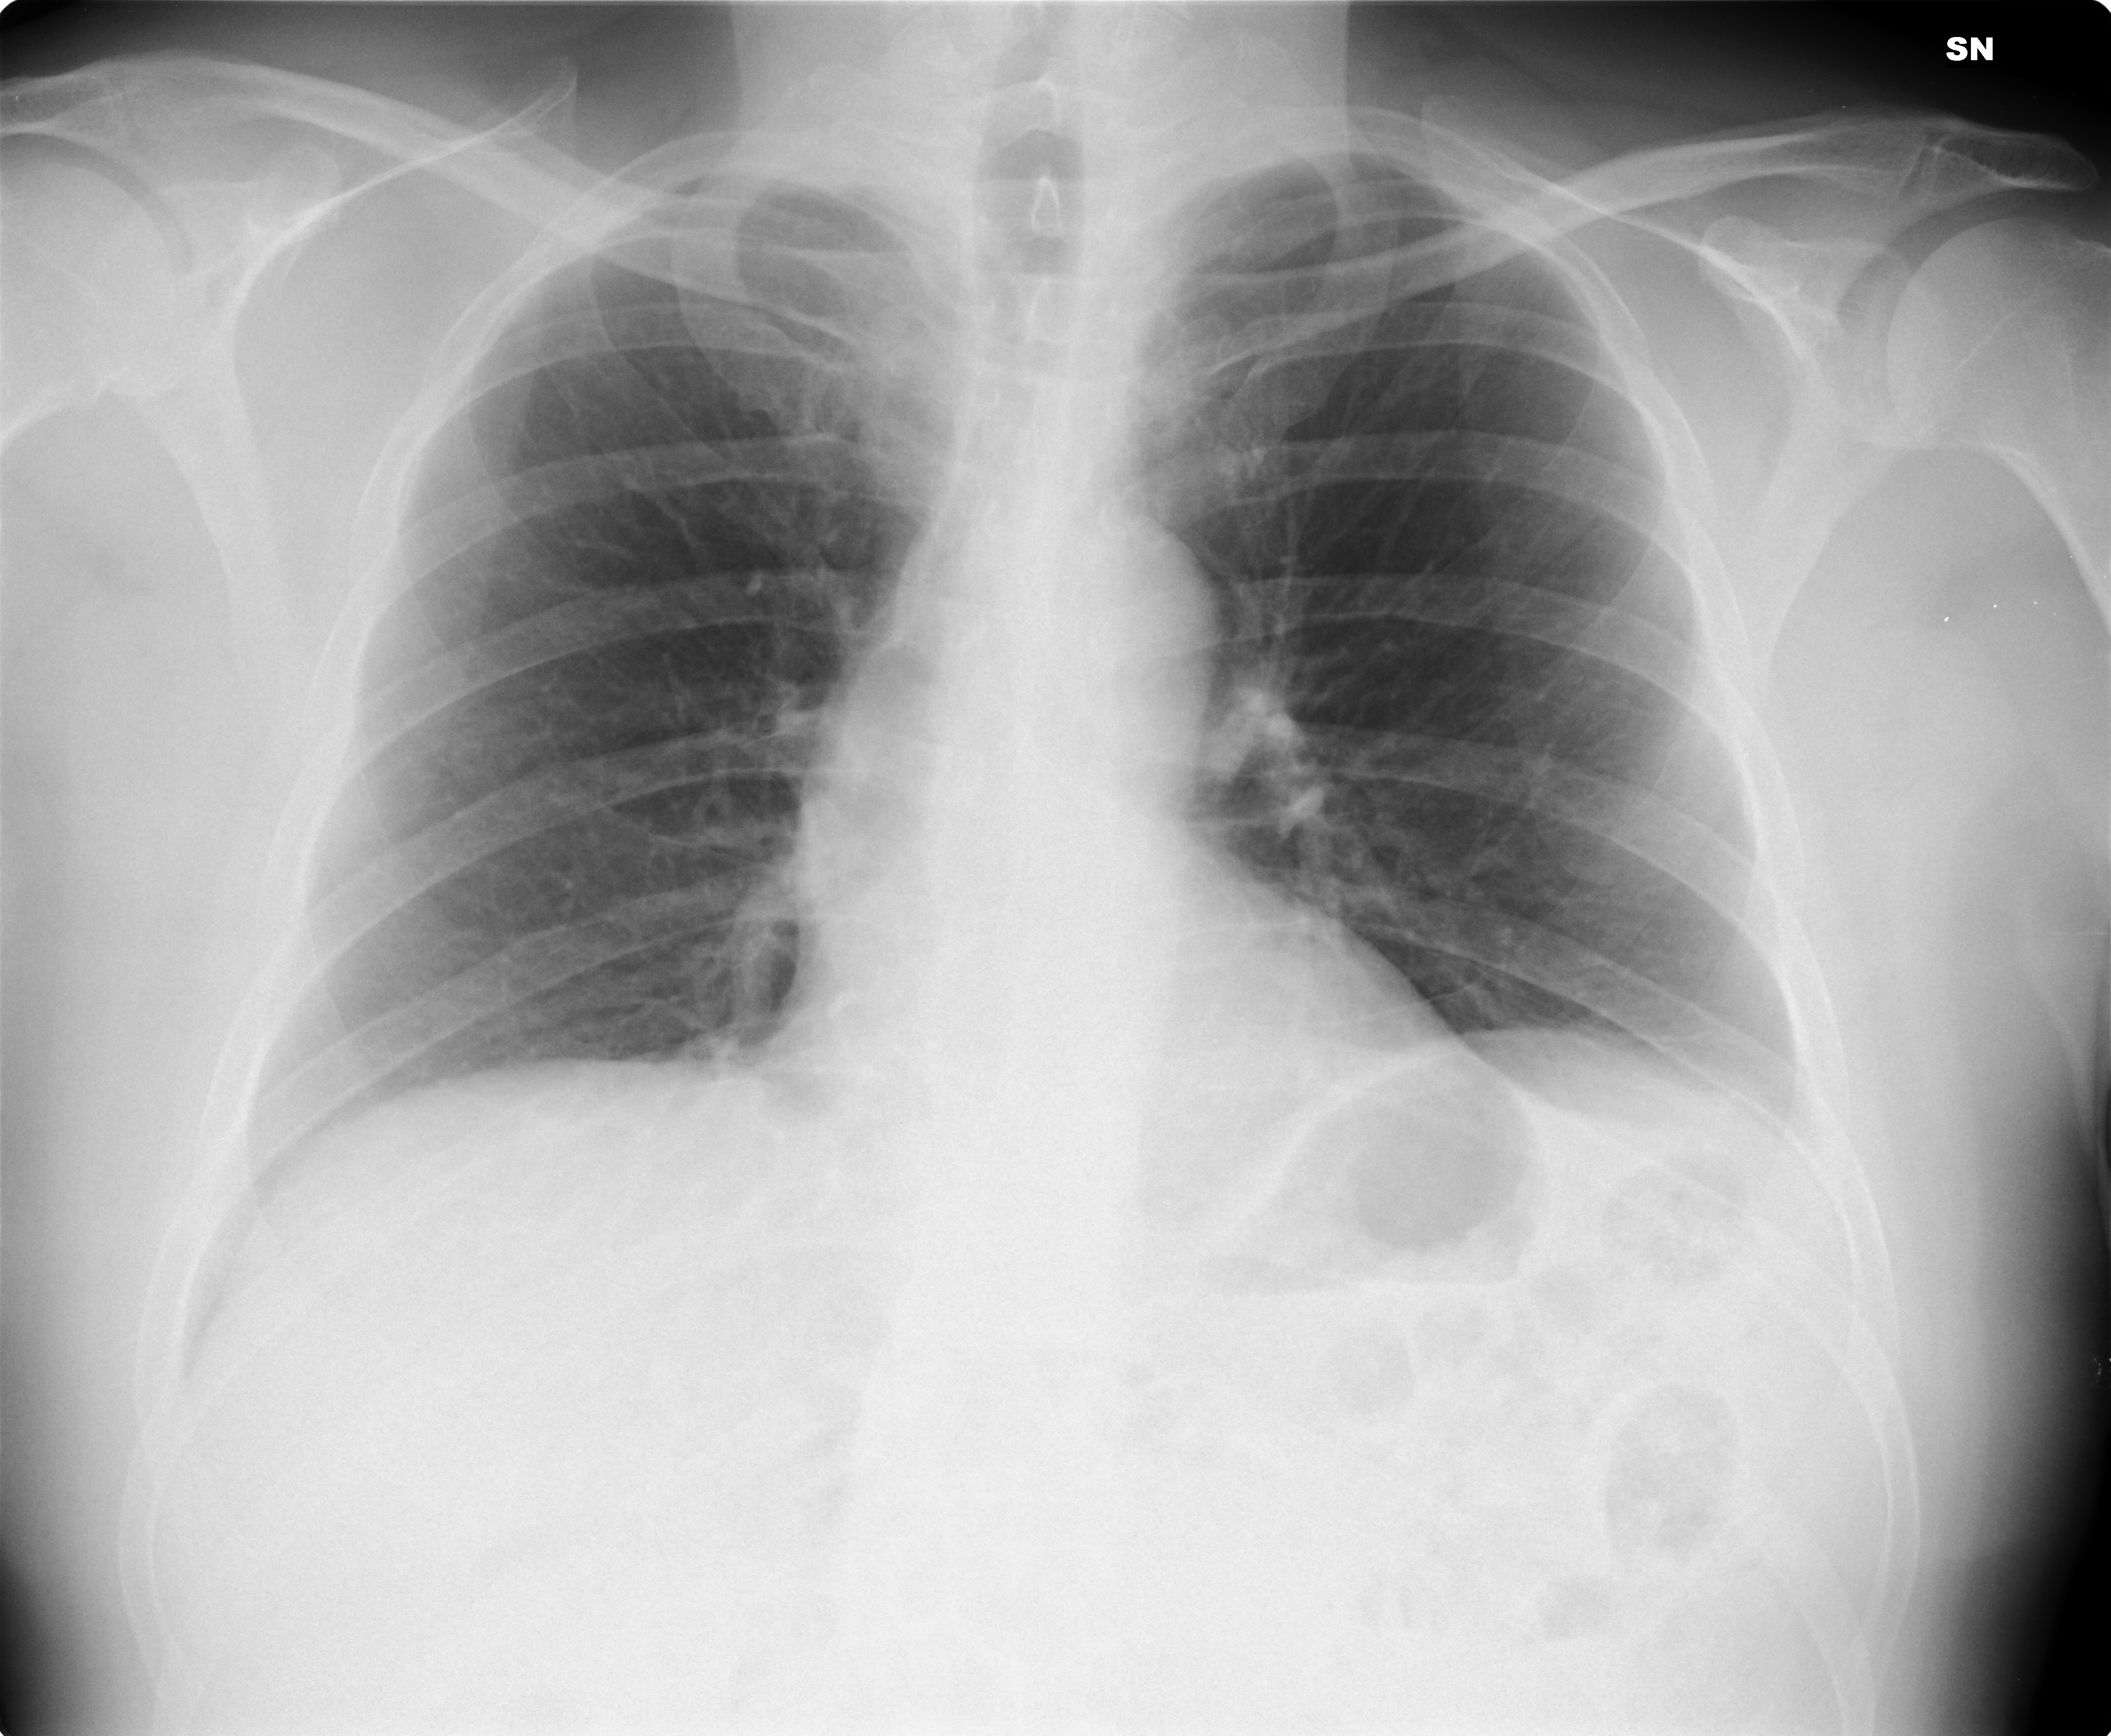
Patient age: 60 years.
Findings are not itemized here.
{"exam": "CXR", "sex": "male", "covid19_swab": "negative", "radiologist_review": "no apparent lung pathology"}